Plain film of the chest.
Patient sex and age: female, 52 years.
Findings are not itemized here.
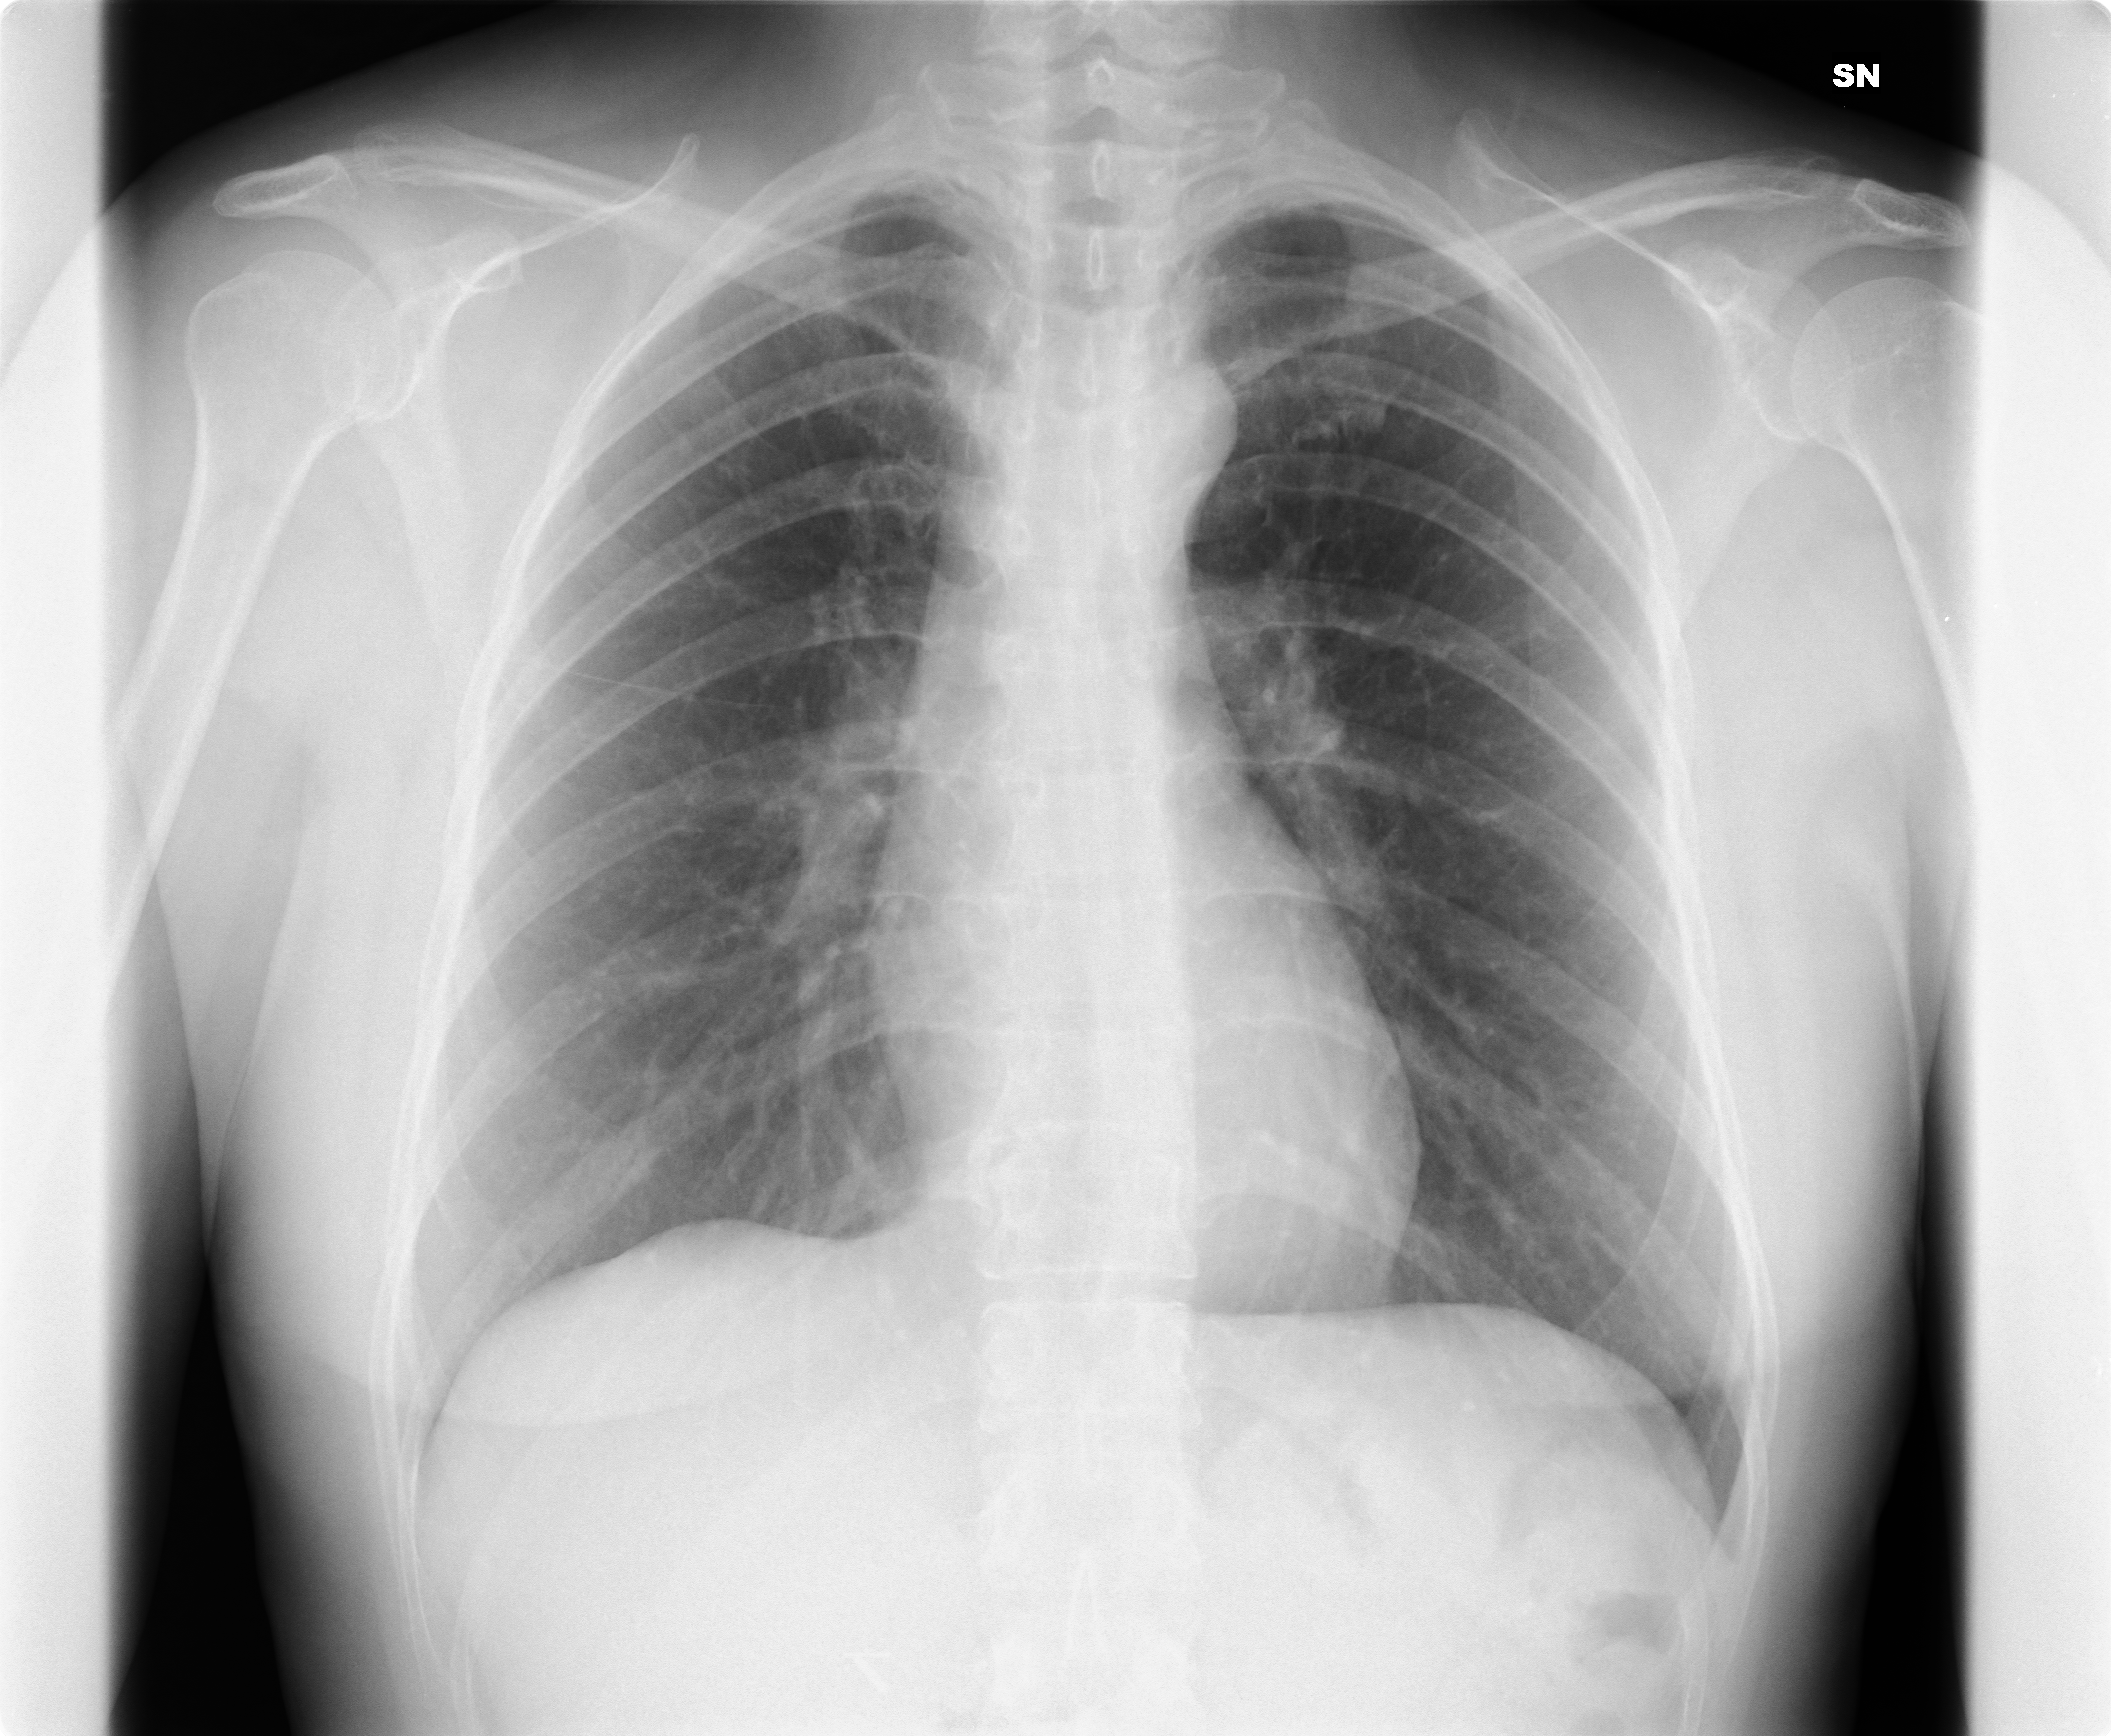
COVID-19 swab result:
Negative.
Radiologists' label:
No apparent lung abnormality.